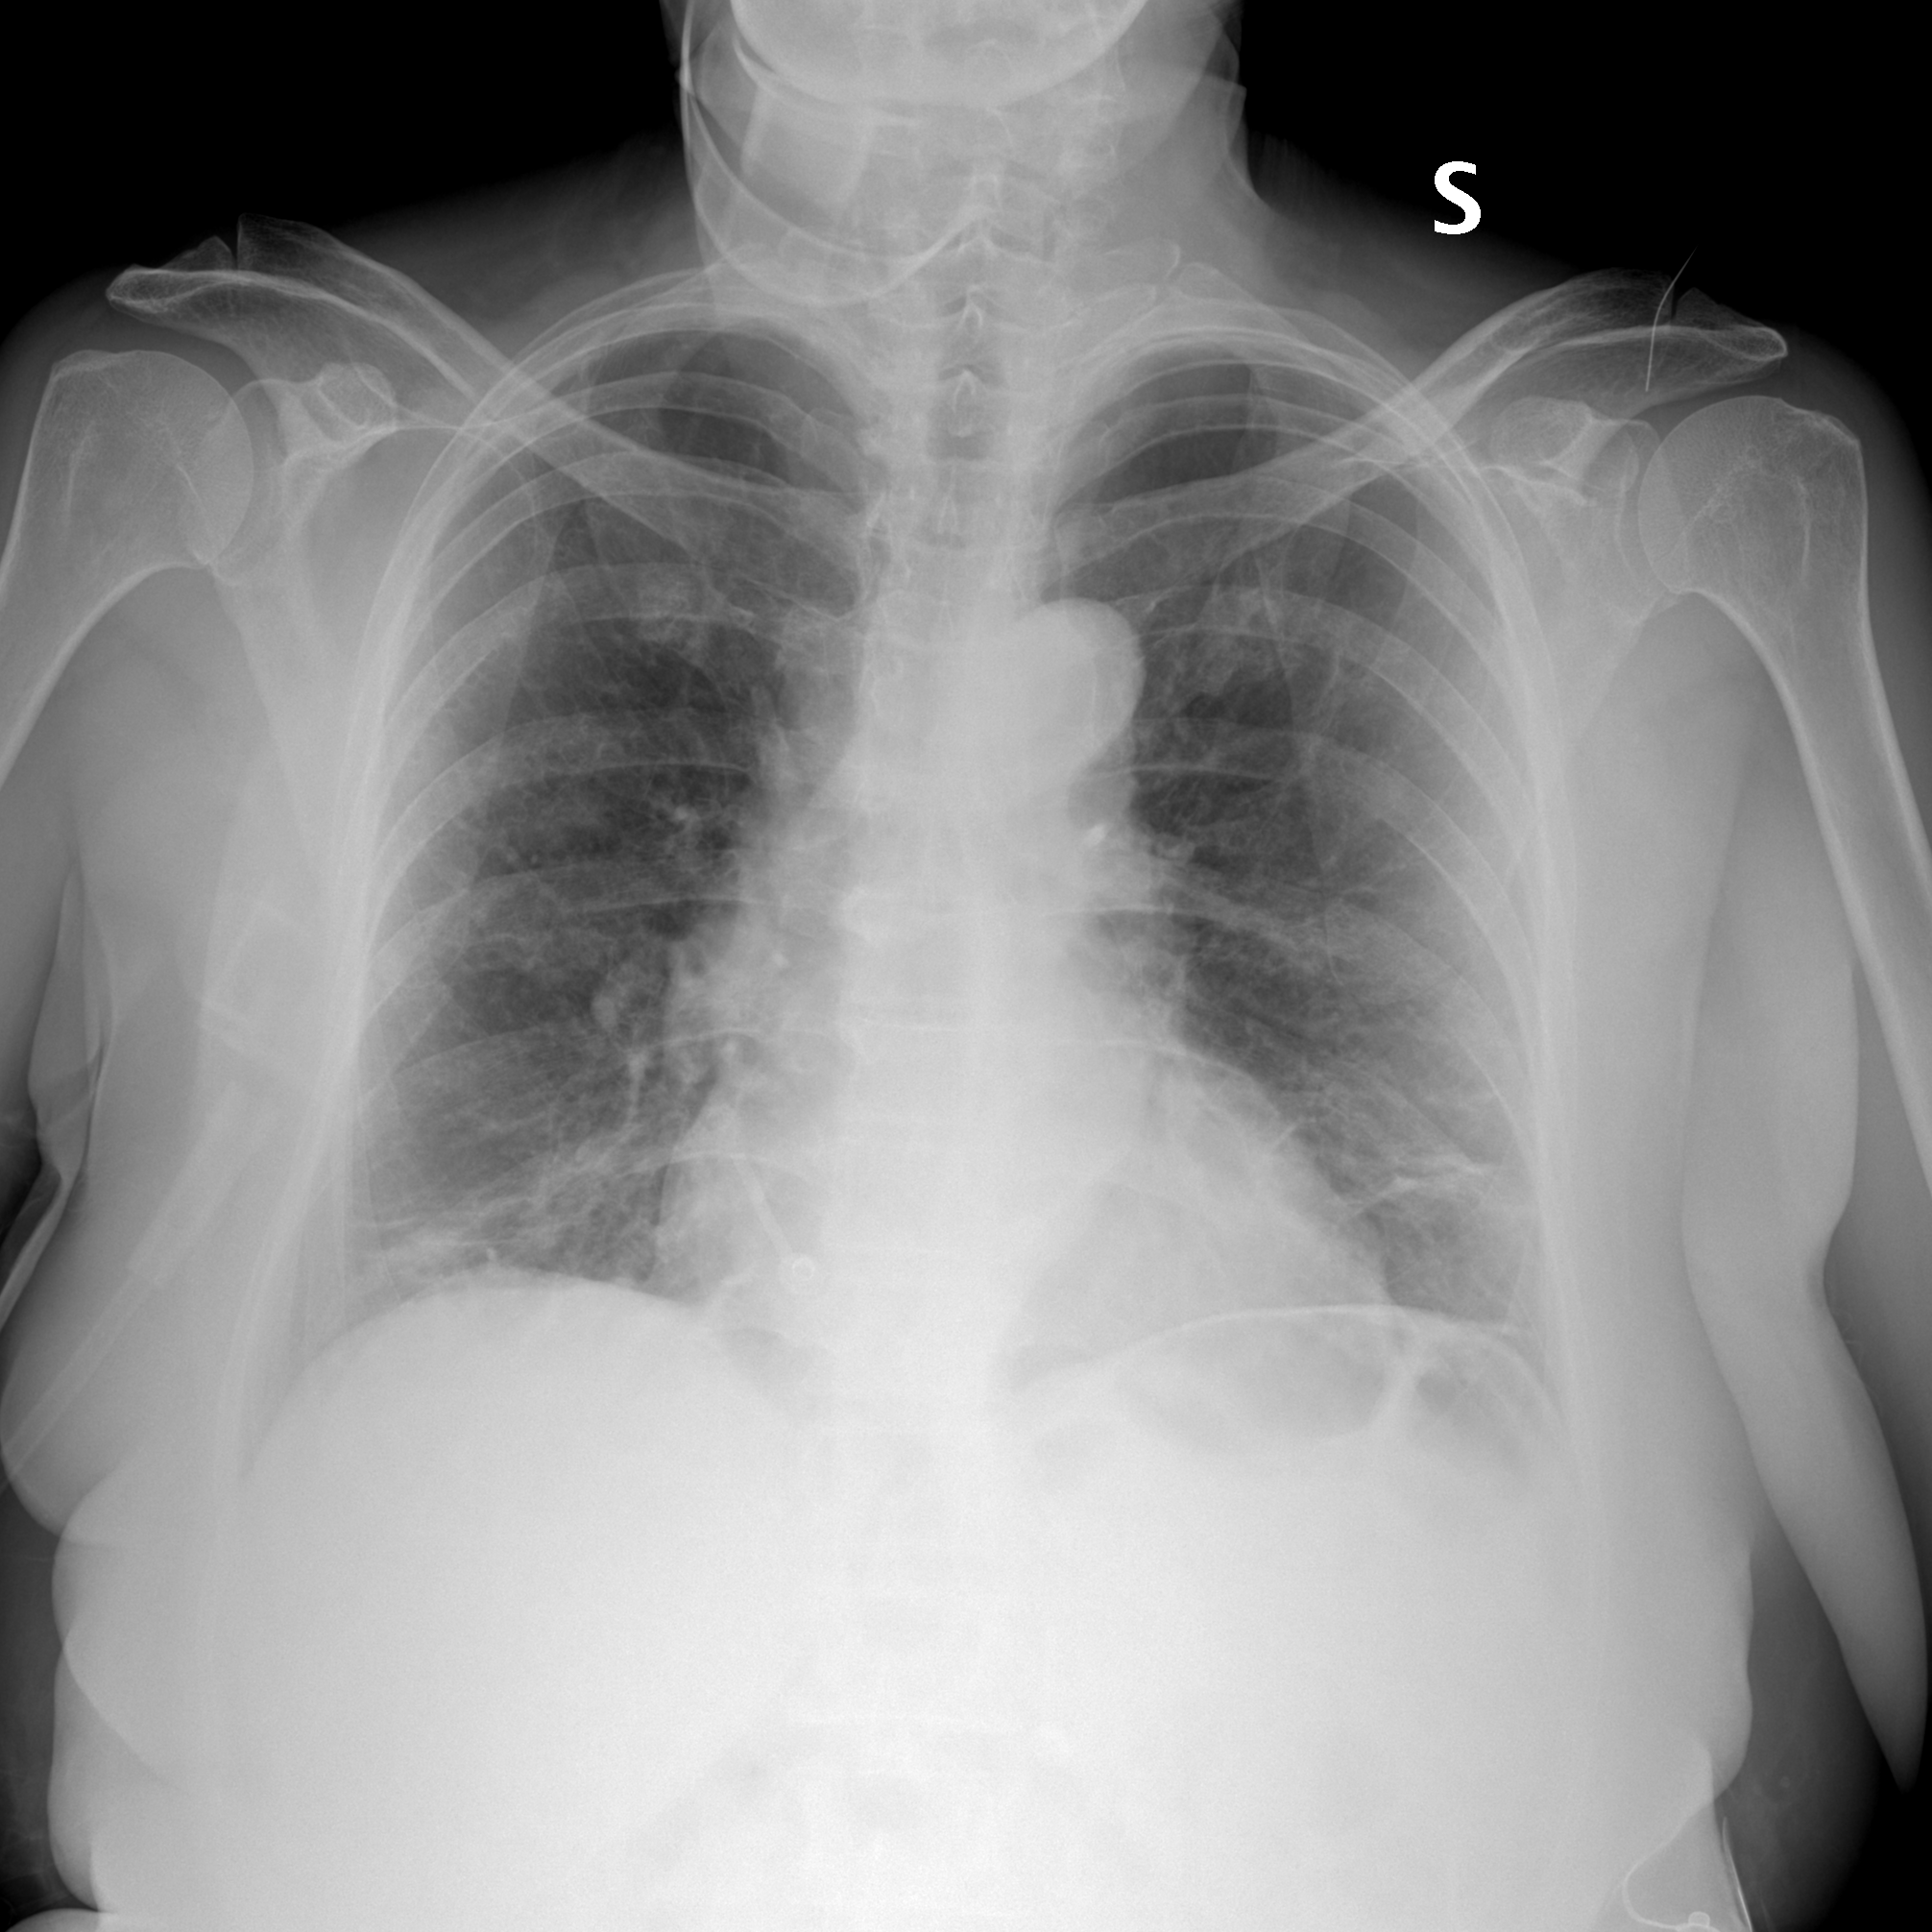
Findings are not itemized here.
{
  "study": "chest X-ray",
  "view": "anteroposterior (AP)",
  "sars_cov_2_swab": "positive"
}